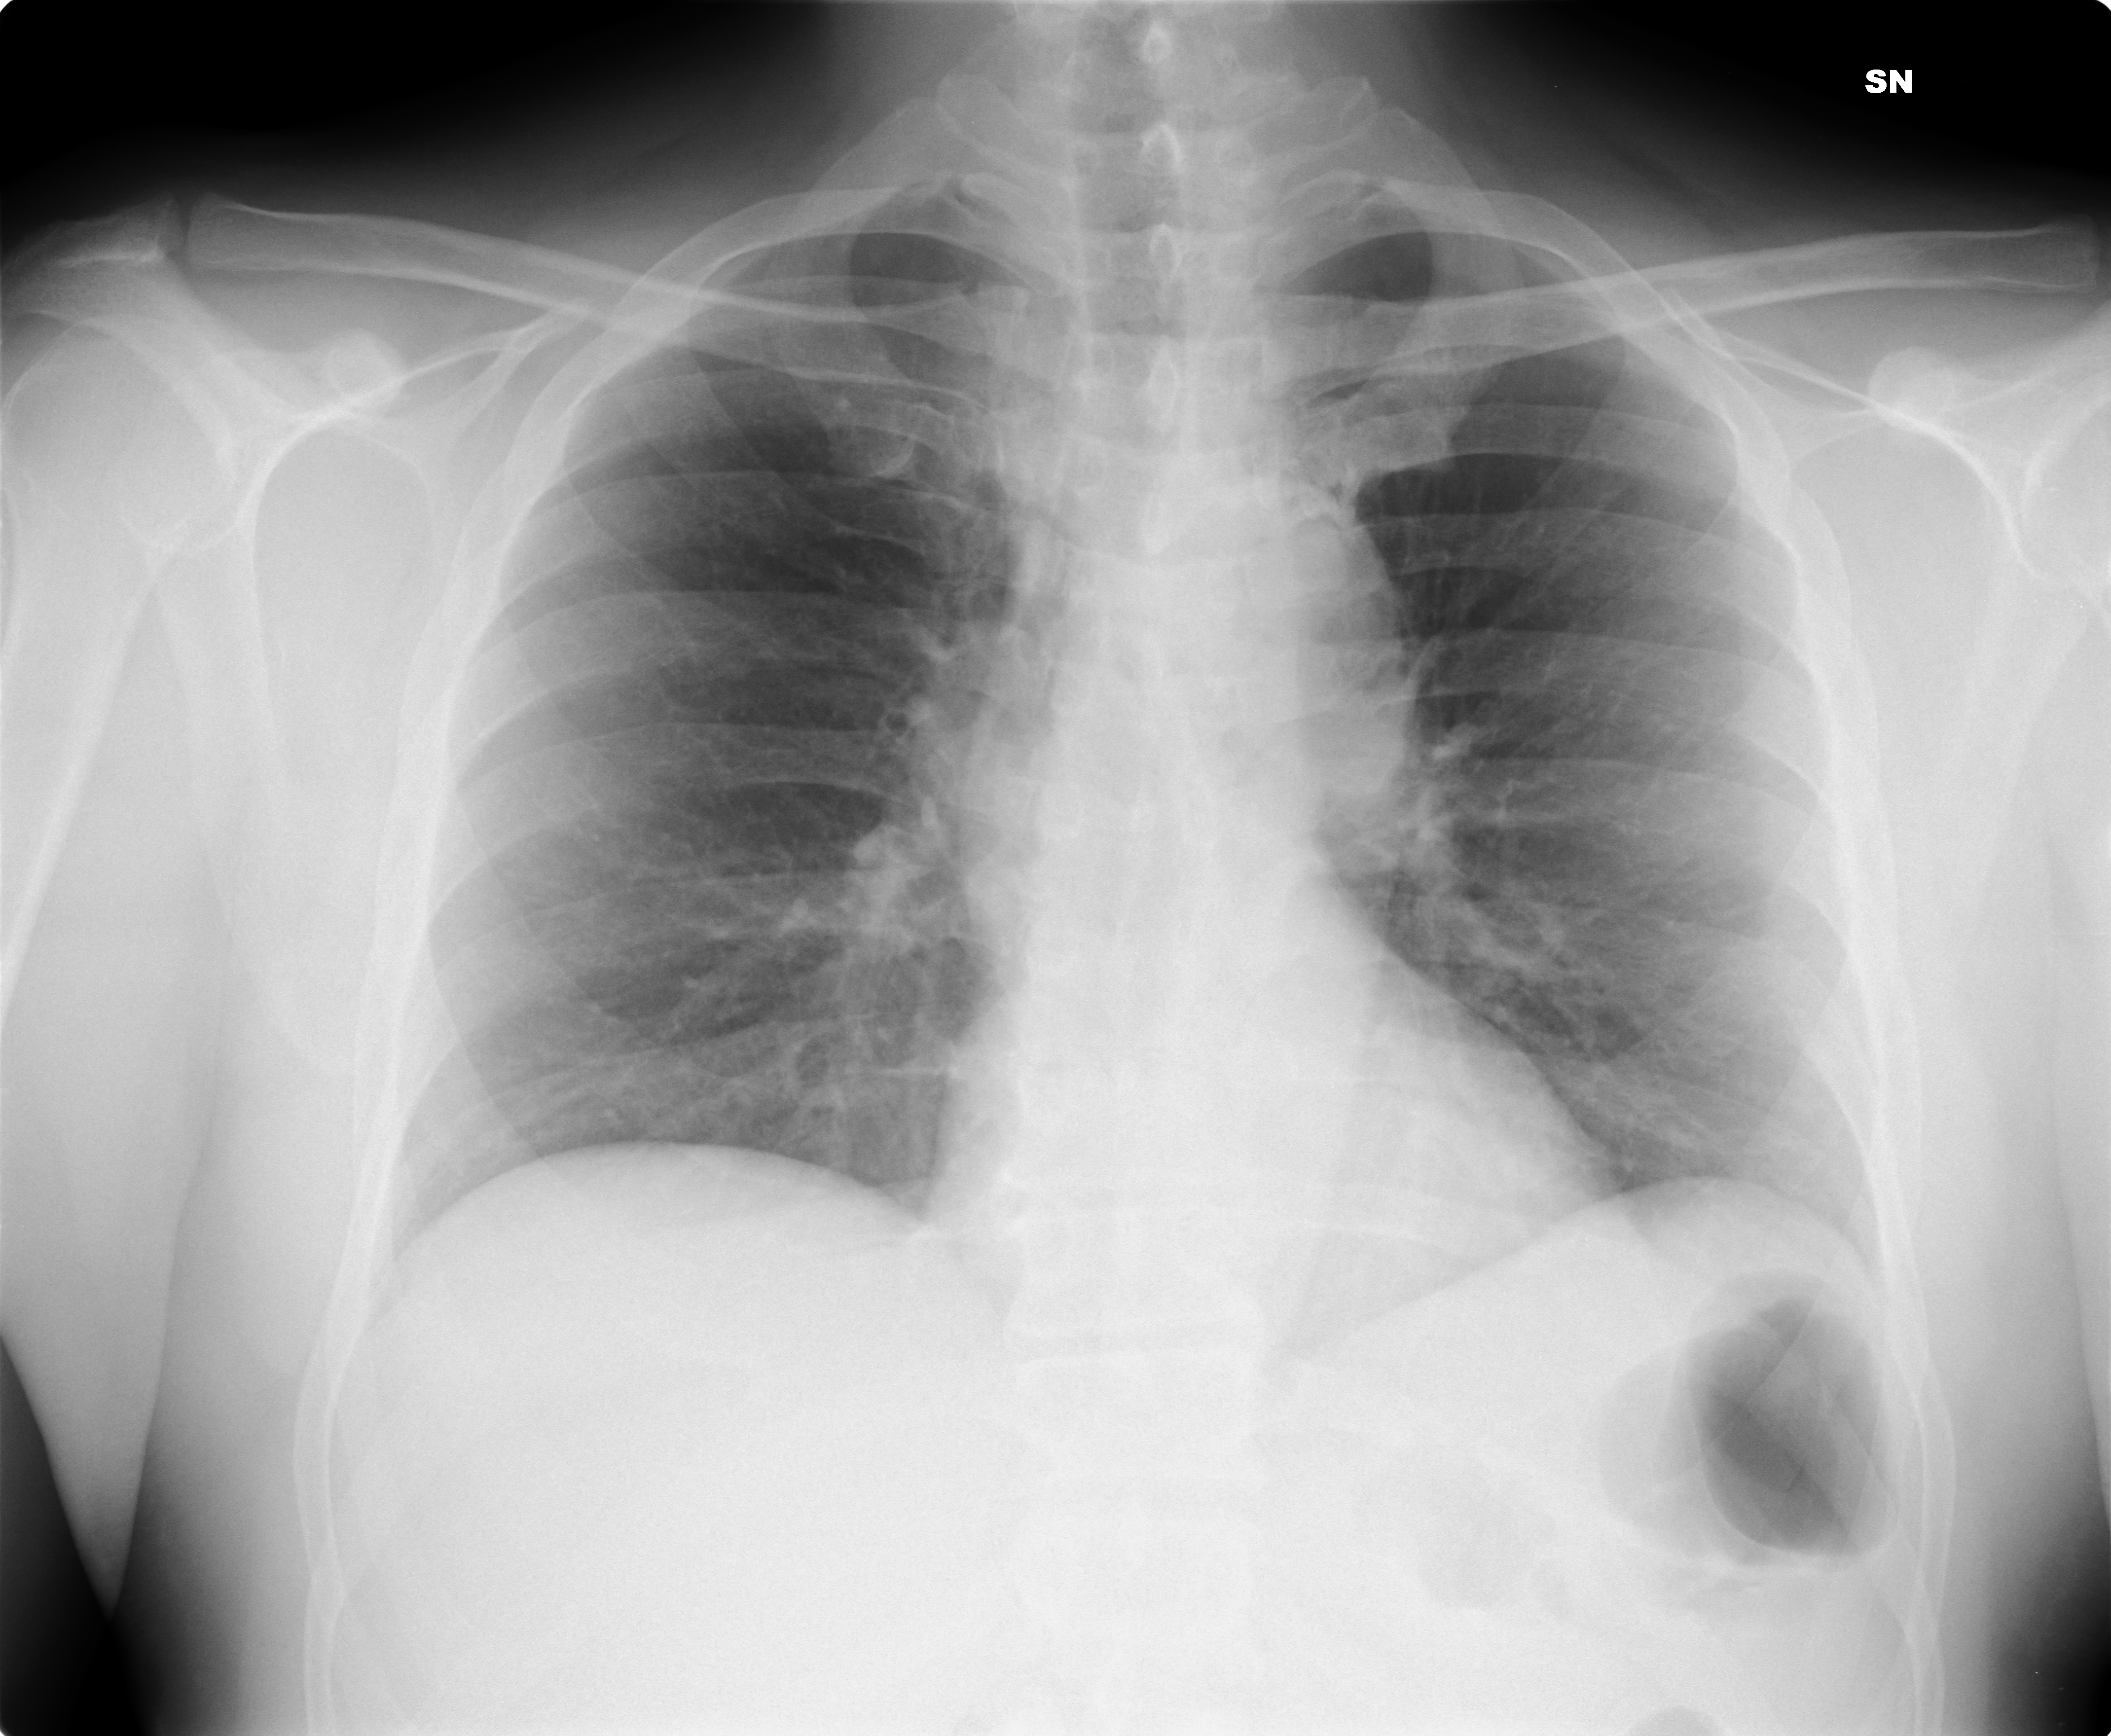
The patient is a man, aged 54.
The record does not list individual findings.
This is a radiograph of the chest.
The patient's COVID-19 swab test came back negative.
Review by radiologists found no apparent lung pathology.